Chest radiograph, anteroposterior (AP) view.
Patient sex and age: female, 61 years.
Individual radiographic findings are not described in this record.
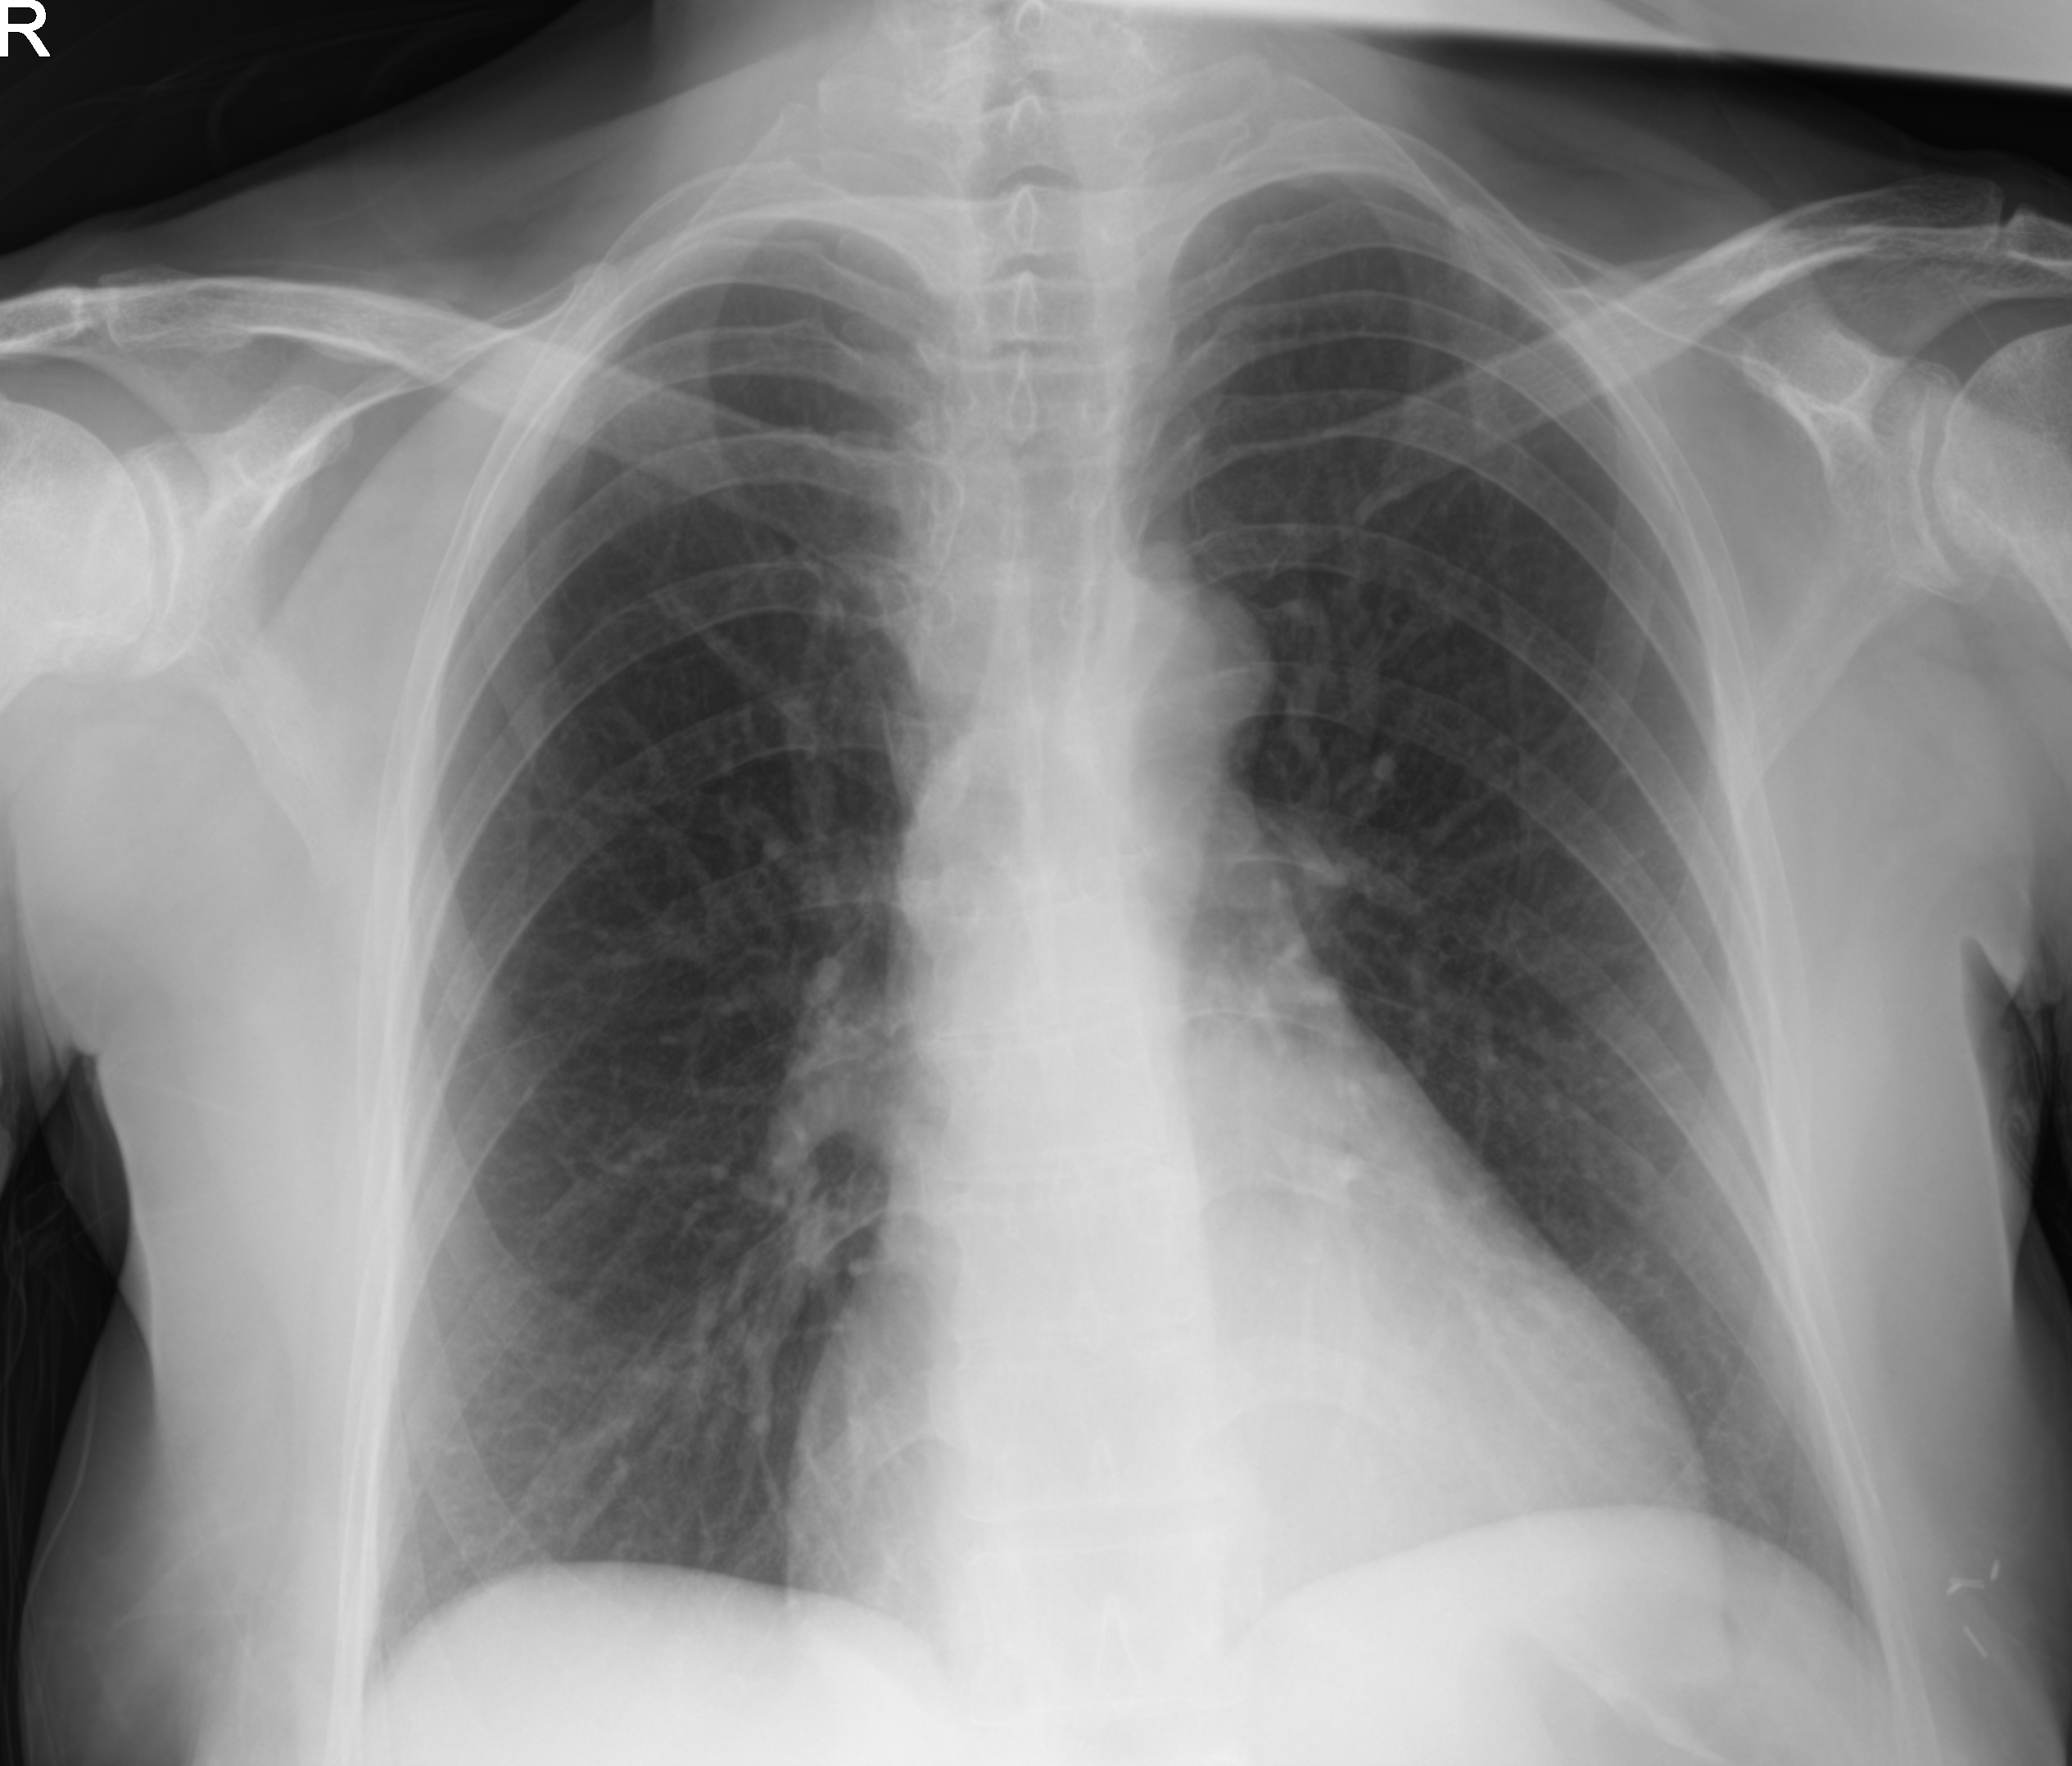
LABORATORY (SARS-CoV-2, nasopharyngeal swab):
Negative.